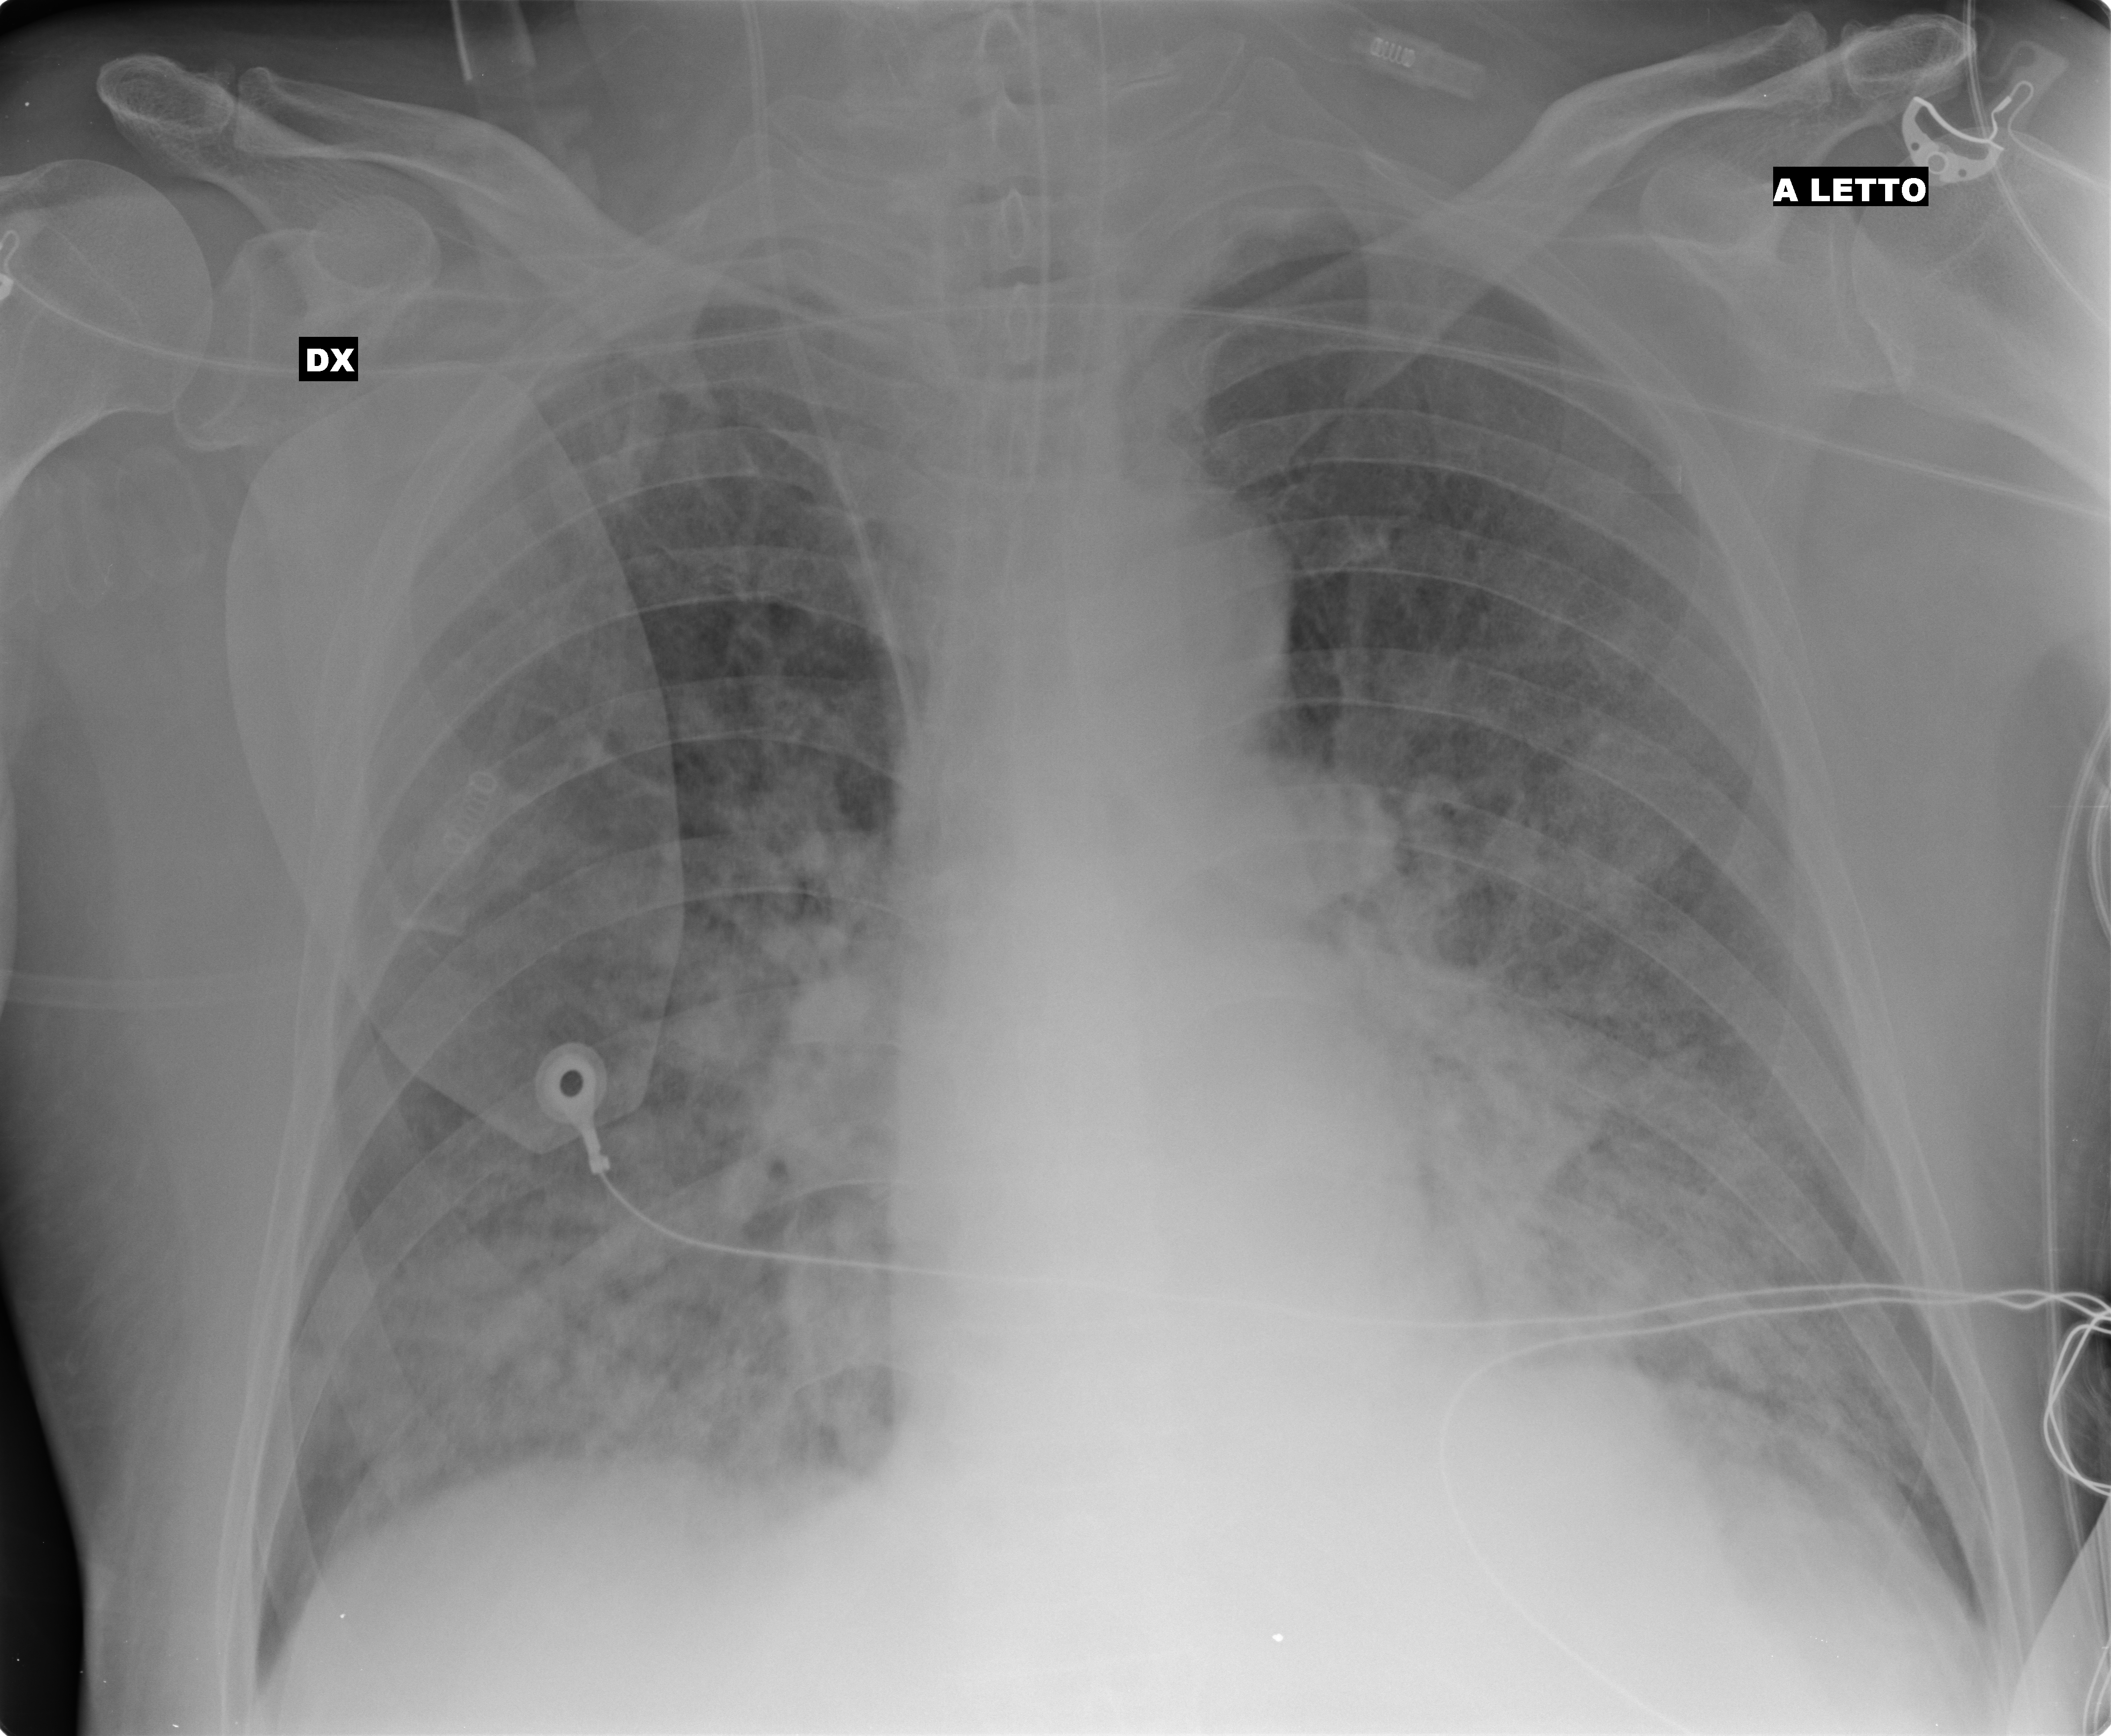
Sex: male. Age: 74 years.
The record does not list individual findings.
This is a radiograph of the chest.
The patient's COVID-19 swab test came back positive.
Radiologists recorded an abnormal finding.